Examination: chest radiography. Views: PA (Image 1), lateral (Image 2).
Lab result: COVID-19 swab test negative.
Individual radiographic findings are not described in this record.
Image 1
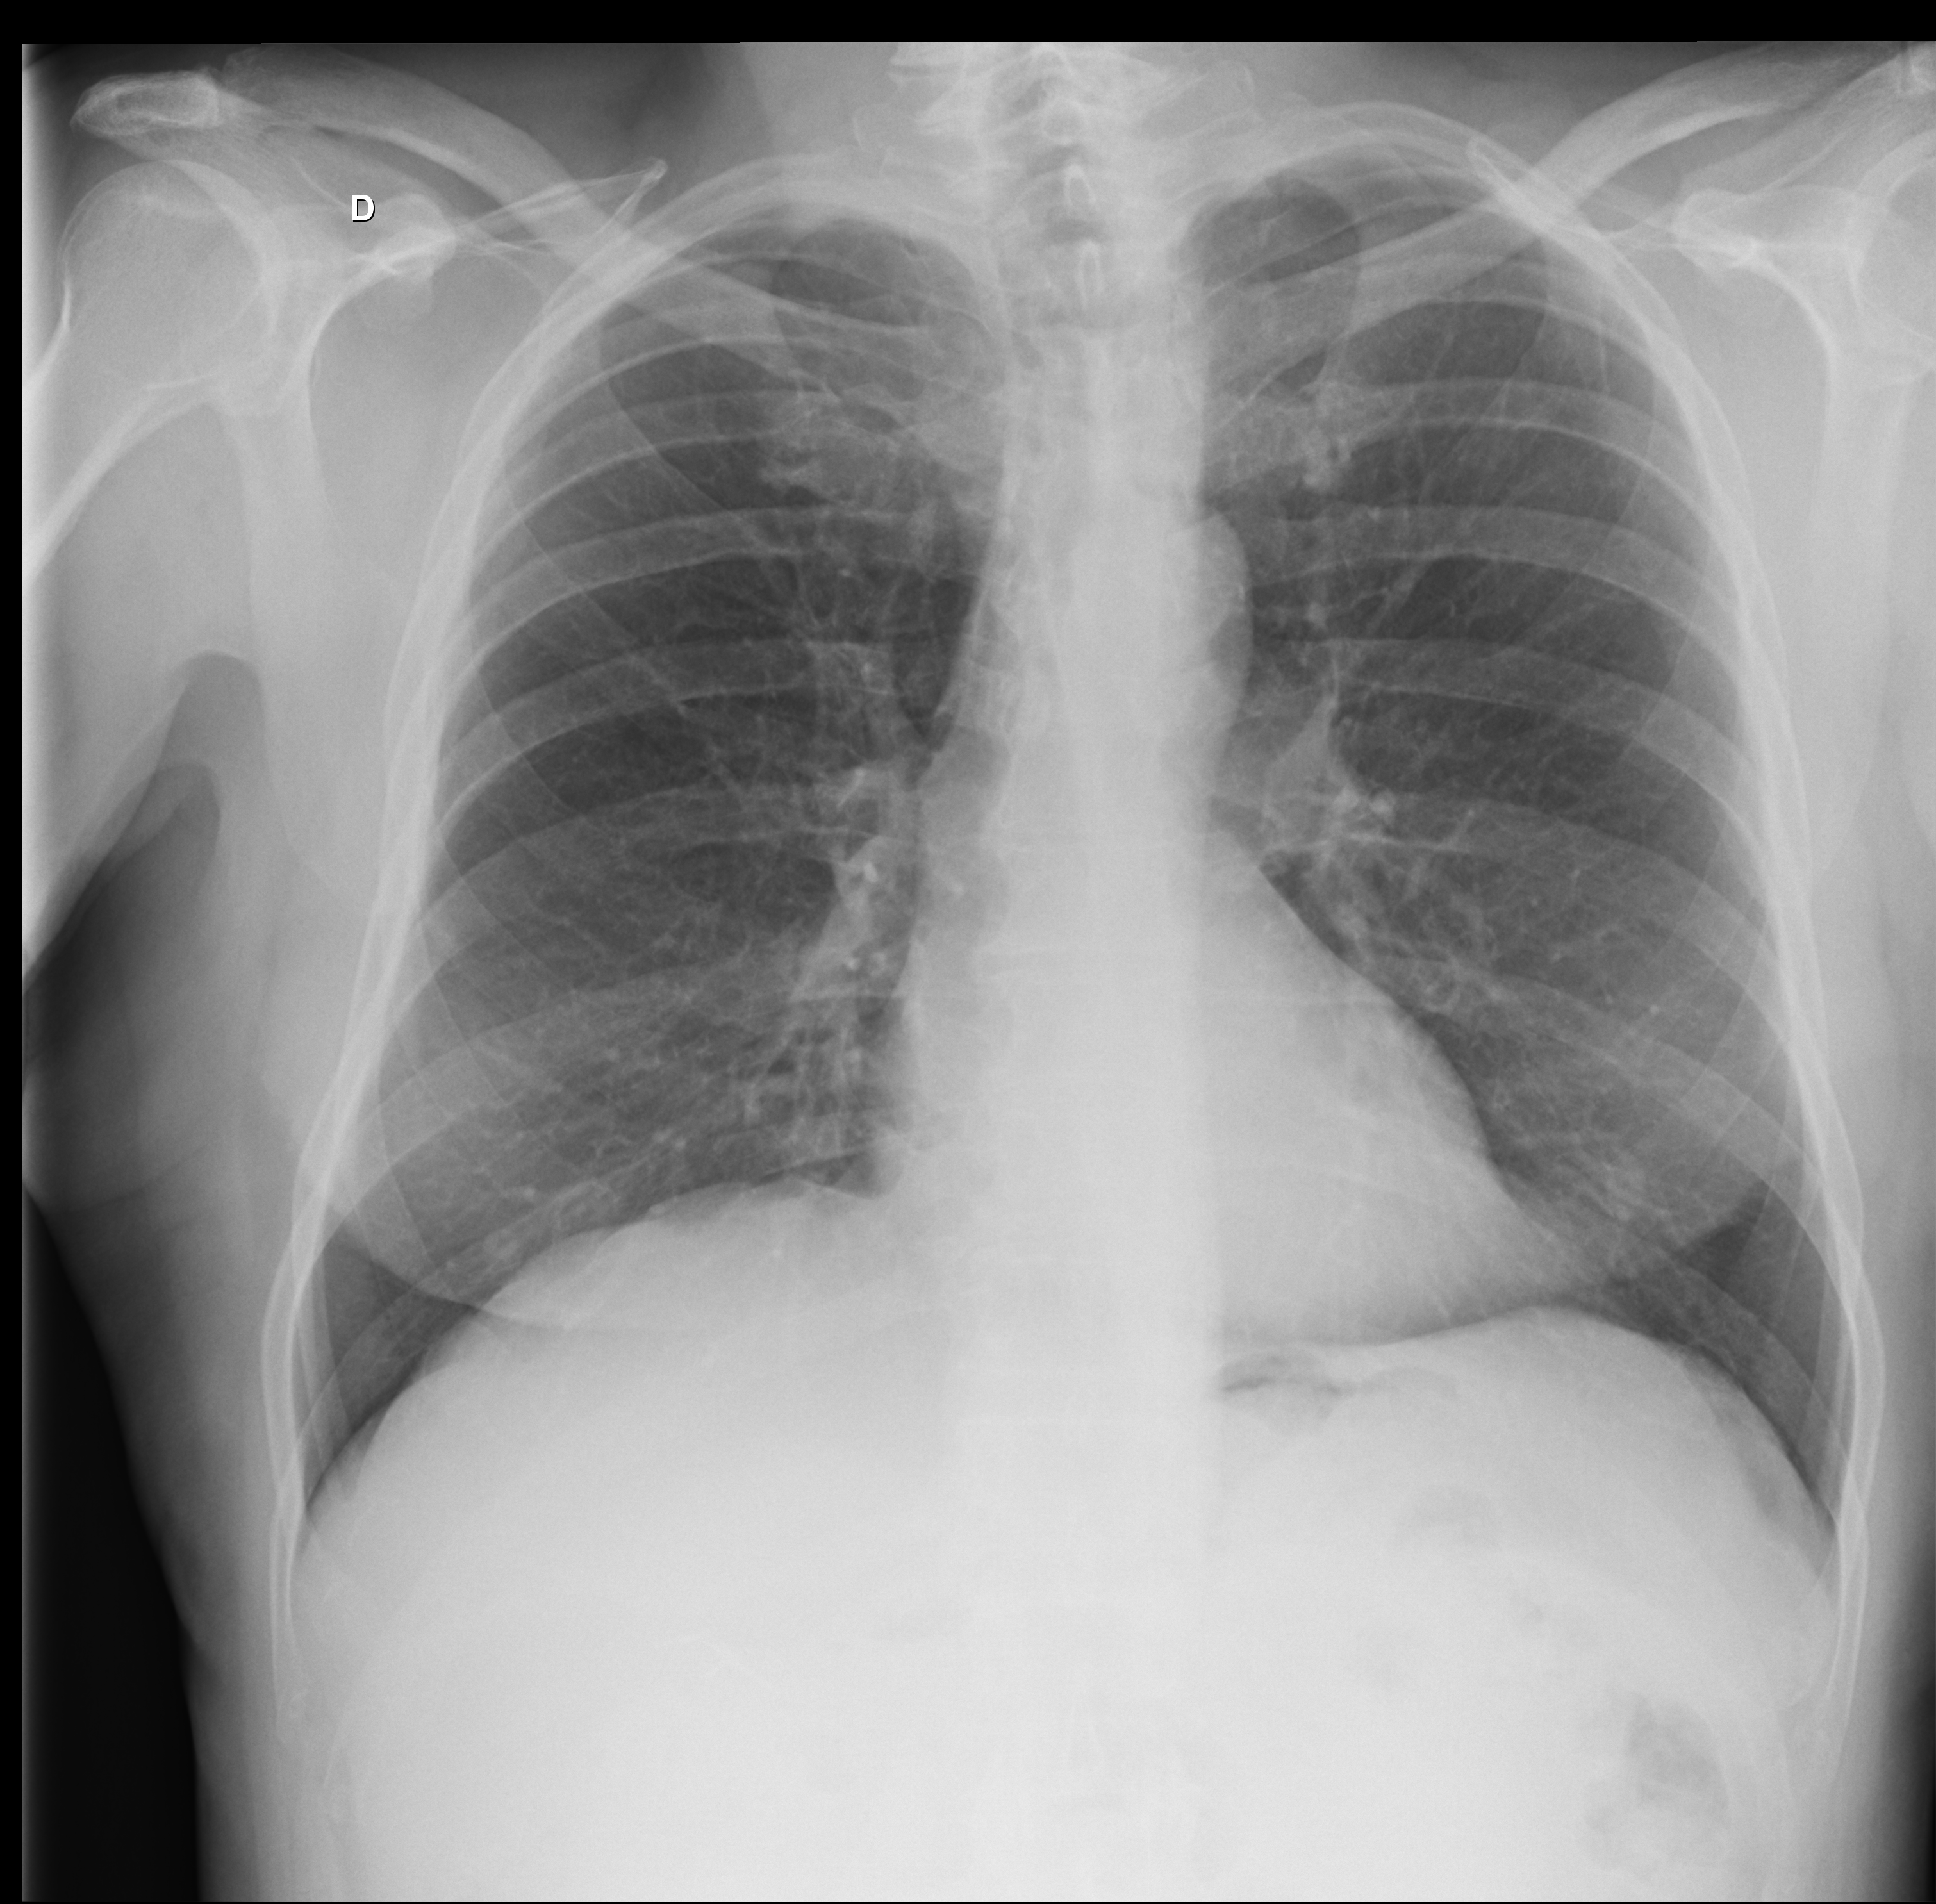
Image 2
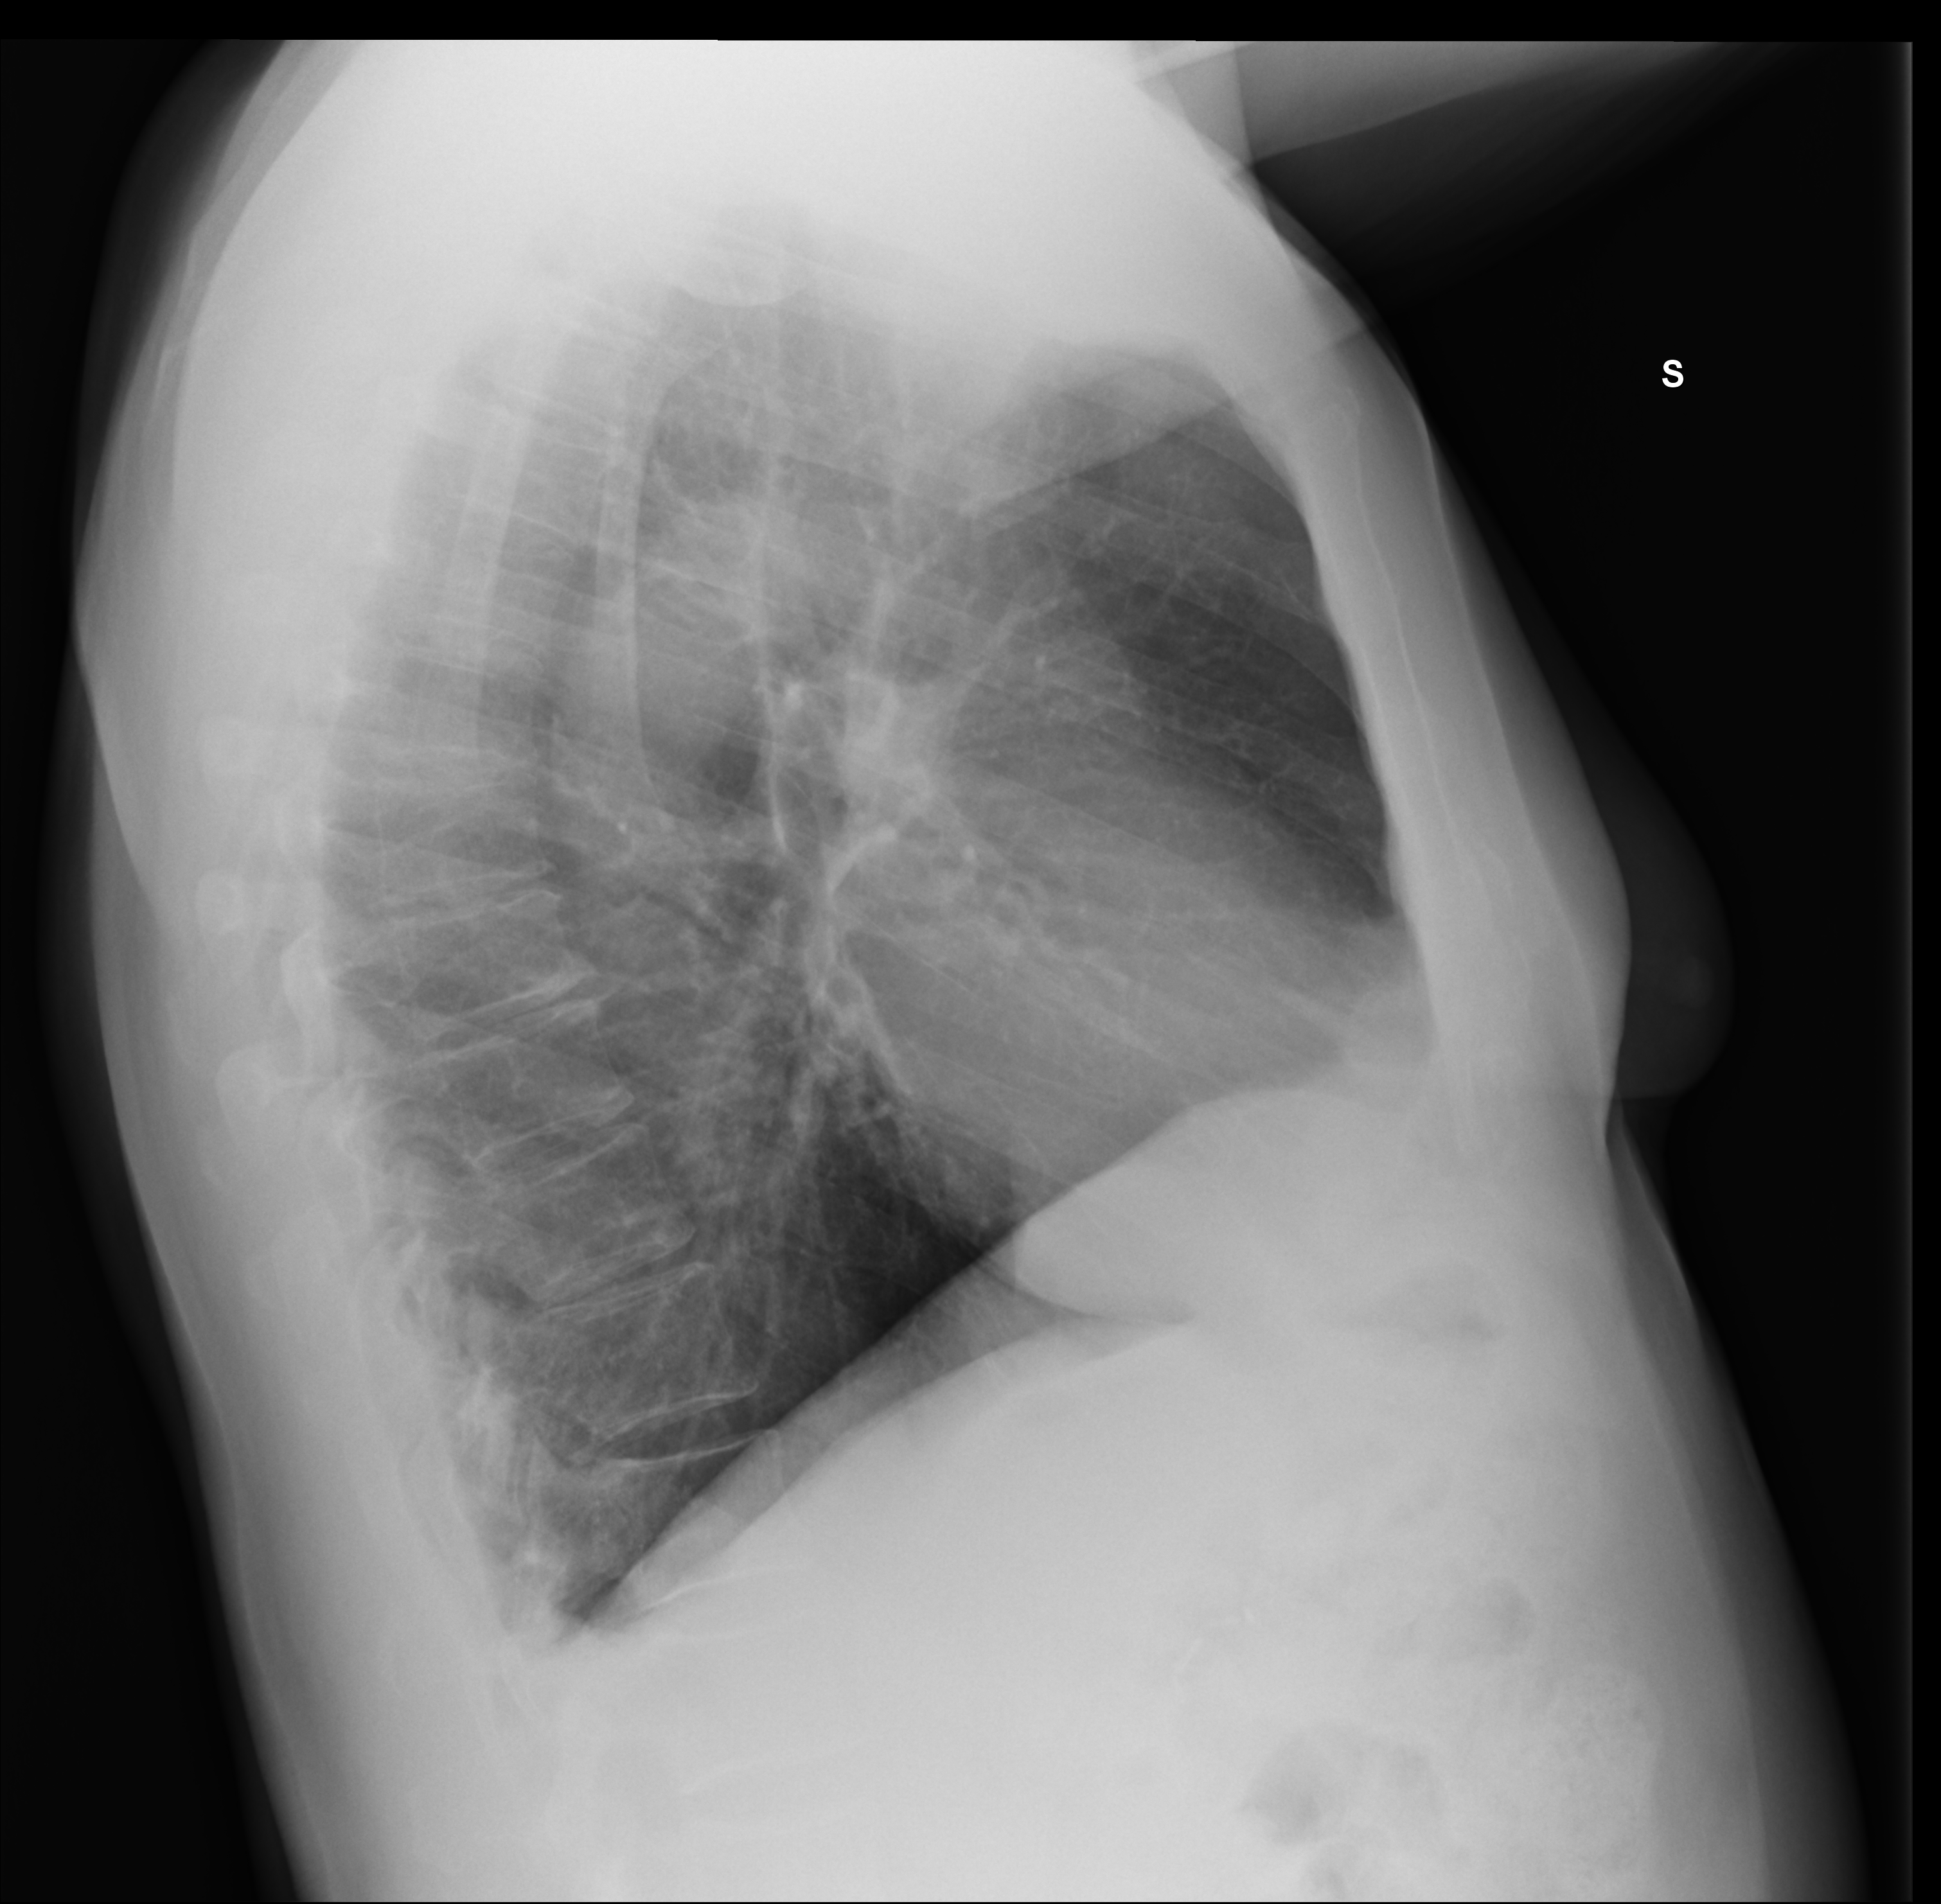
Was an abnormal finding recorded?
No. No apparent lung pathology was recorded.